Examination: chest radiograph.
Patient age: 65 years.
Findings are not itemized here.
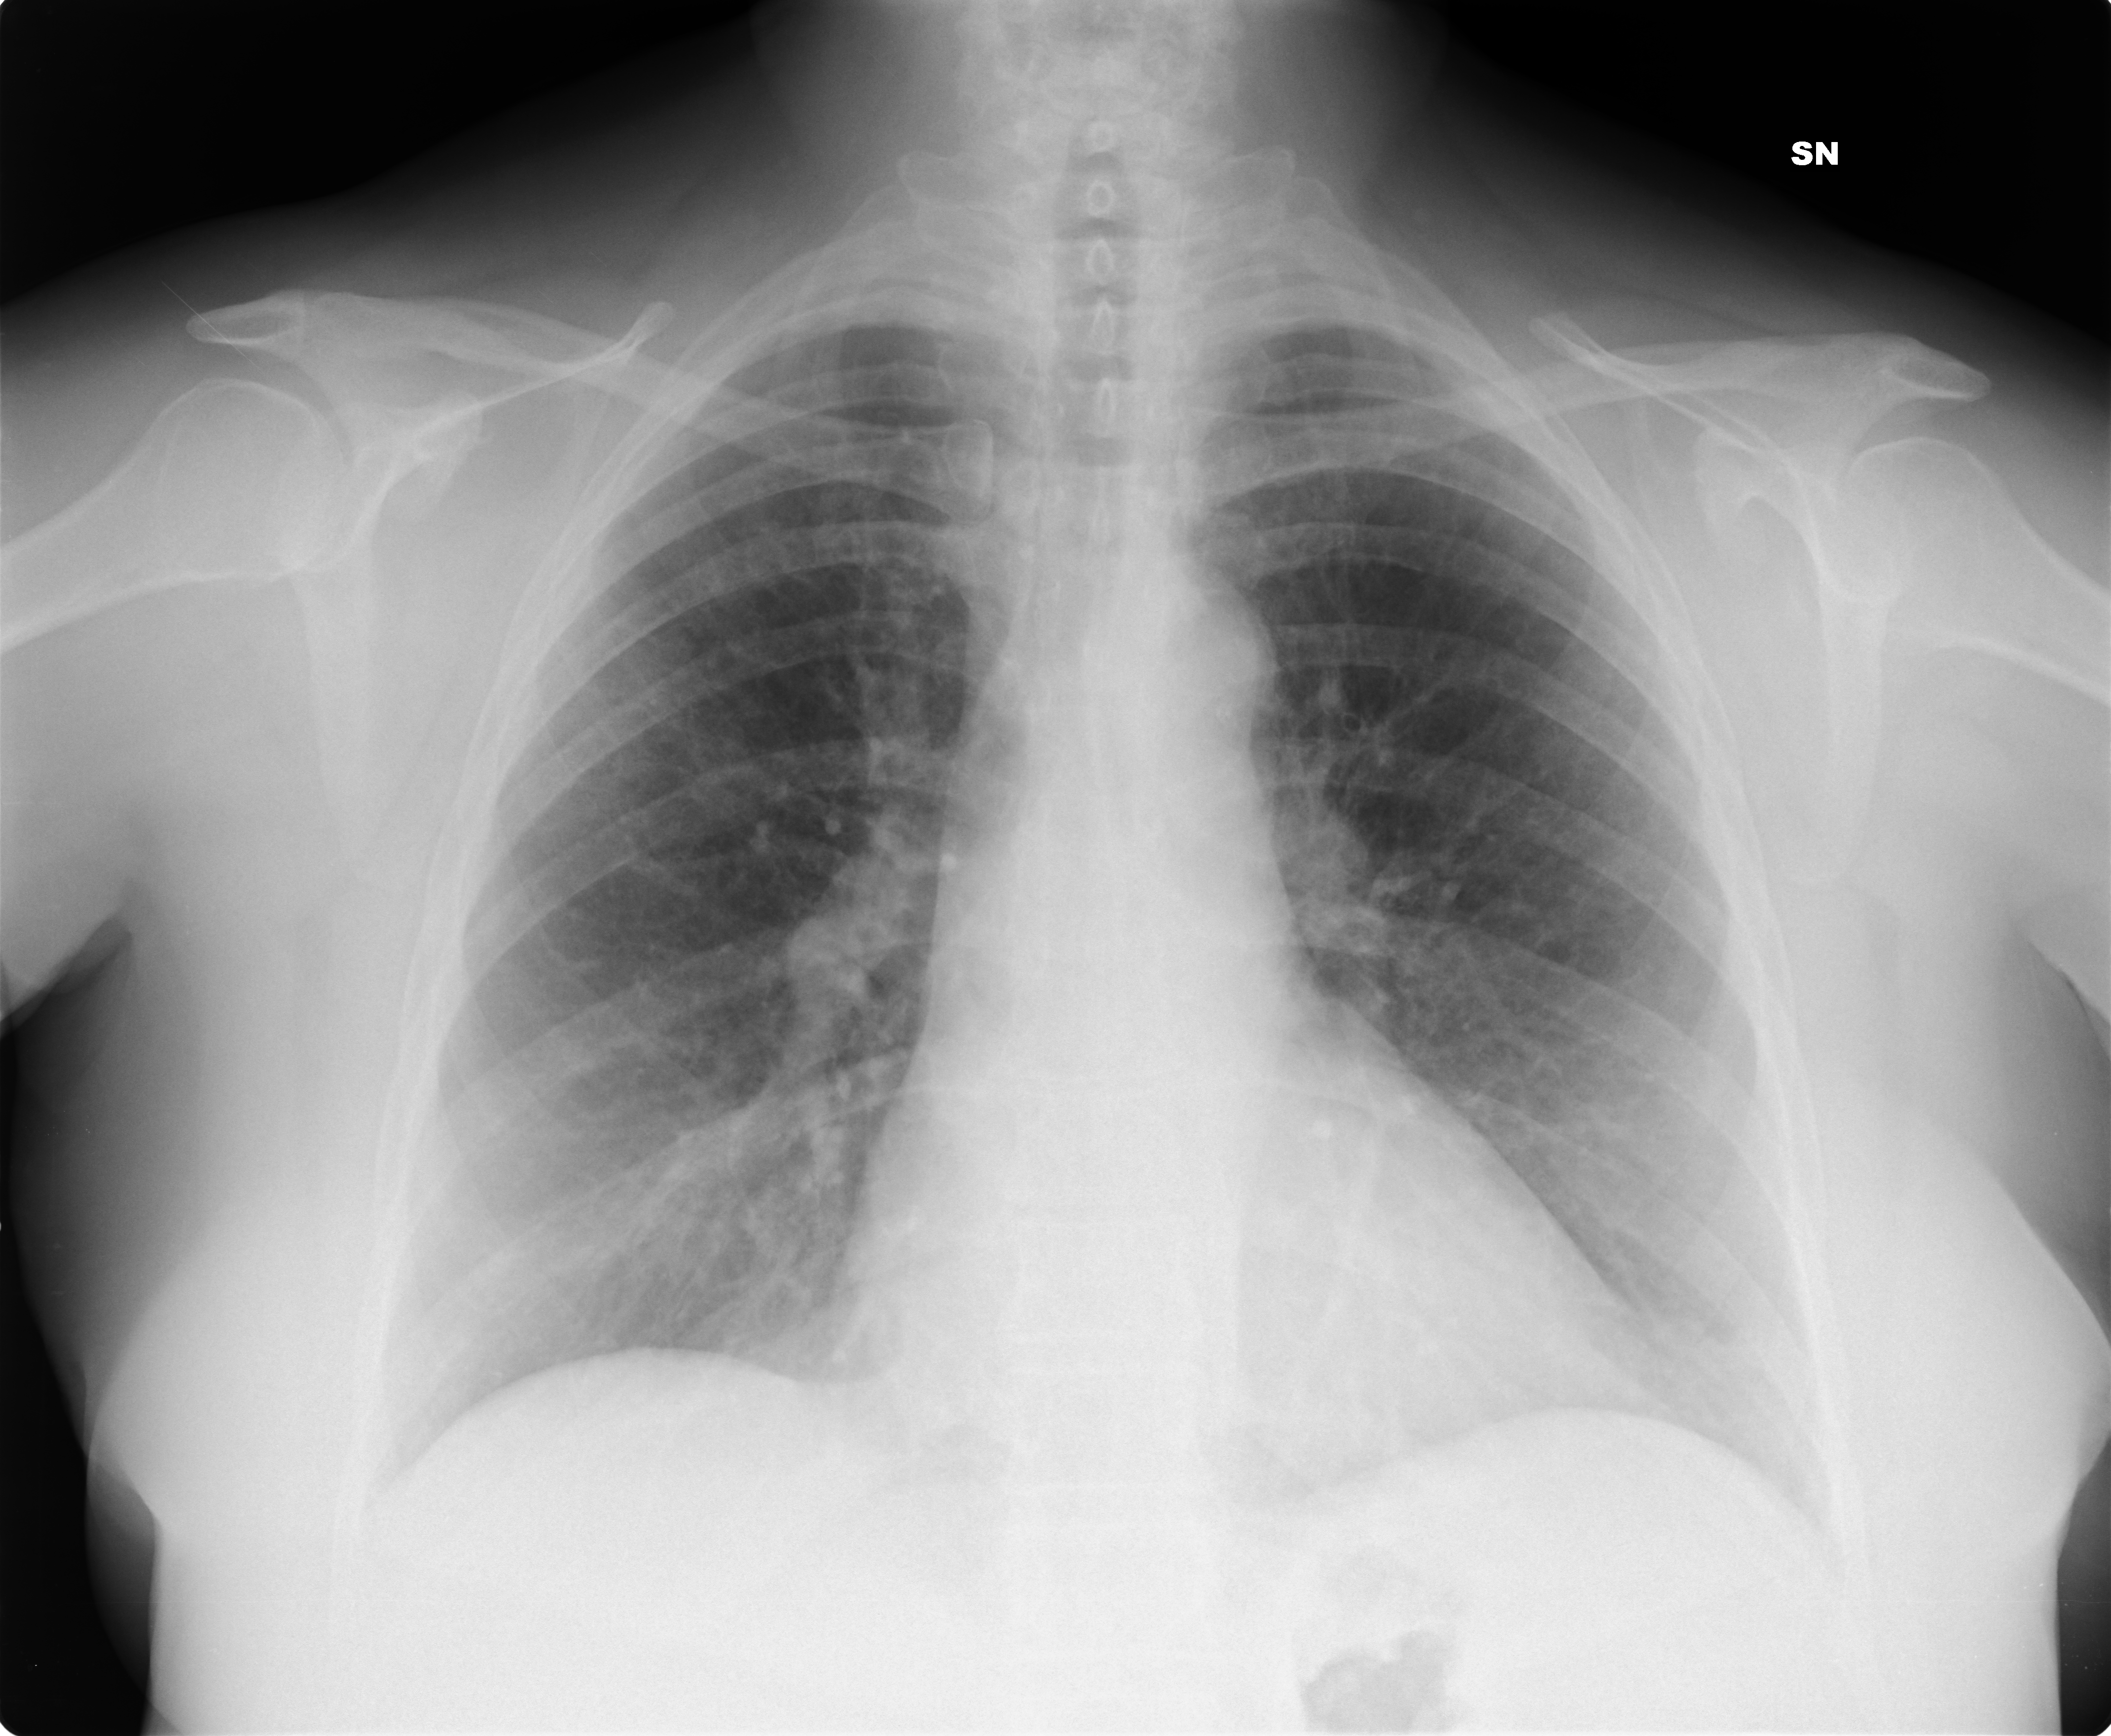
{"sex": "female", "covid19_swab": "positive (virus detected)", "radiologist_review": "no apparent lung abnormality"}